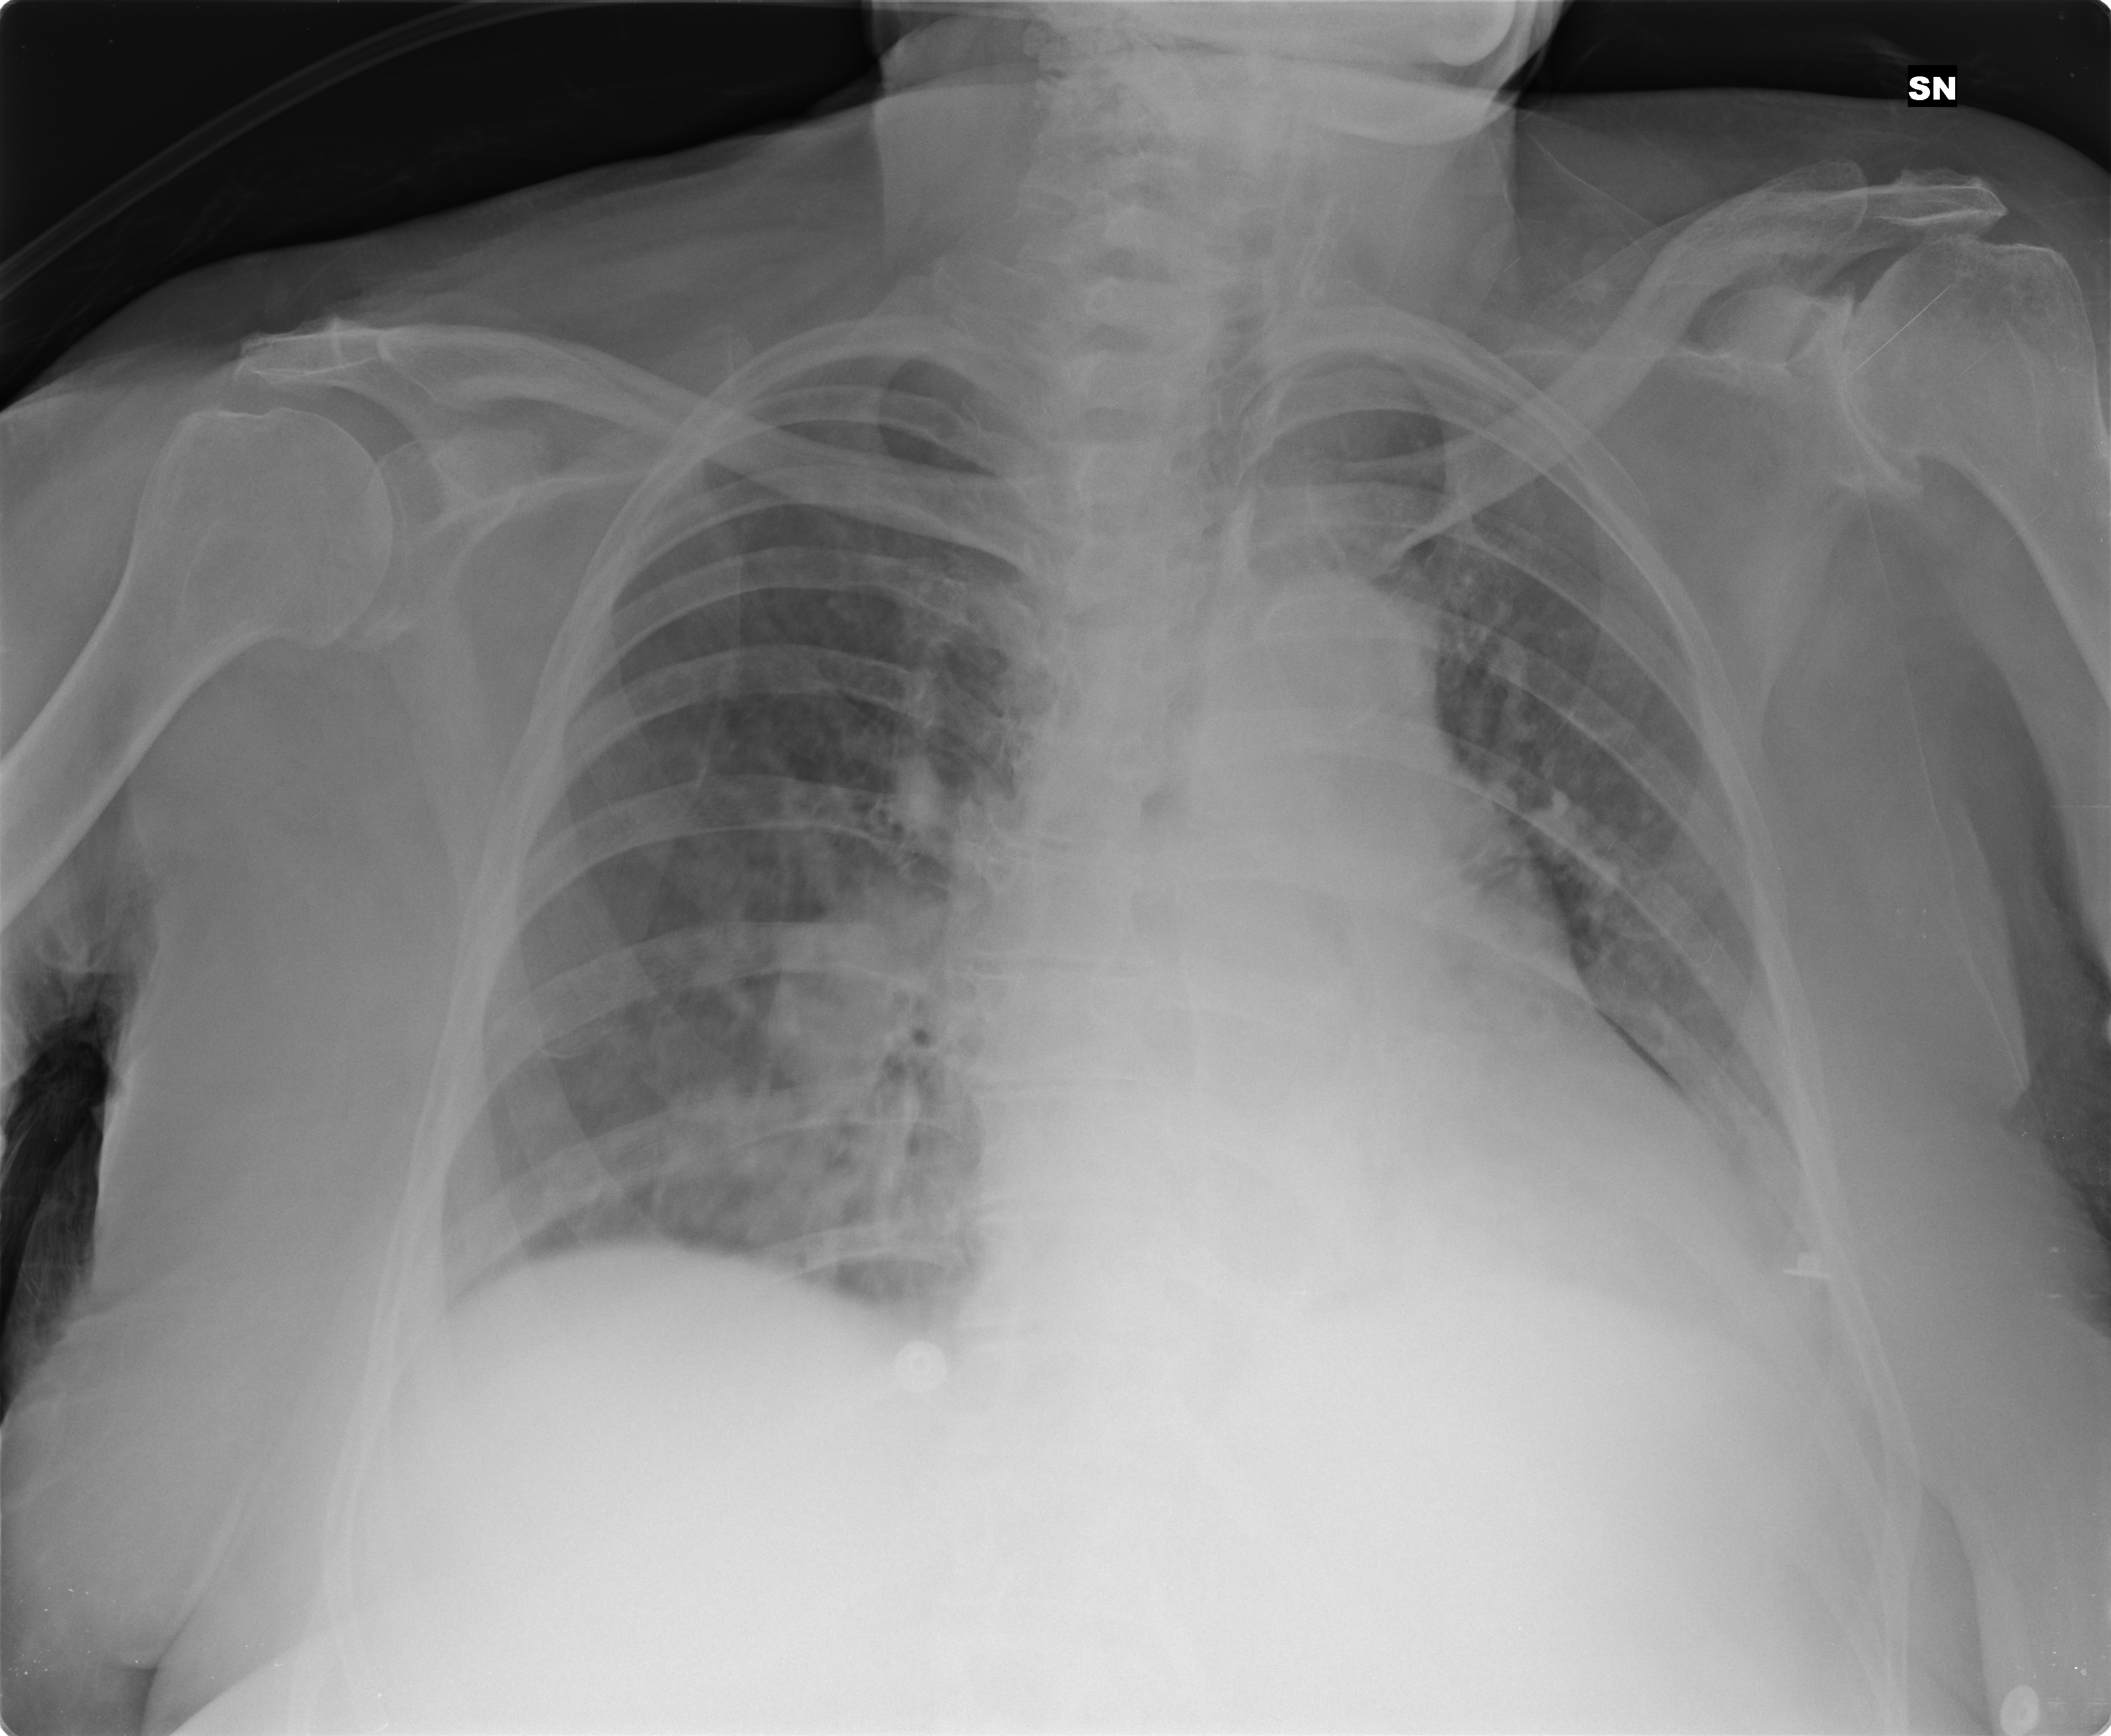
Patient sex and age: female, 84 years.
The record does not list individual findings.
Chest X-ray.
The patient's COVID-19 swab test came back positive.